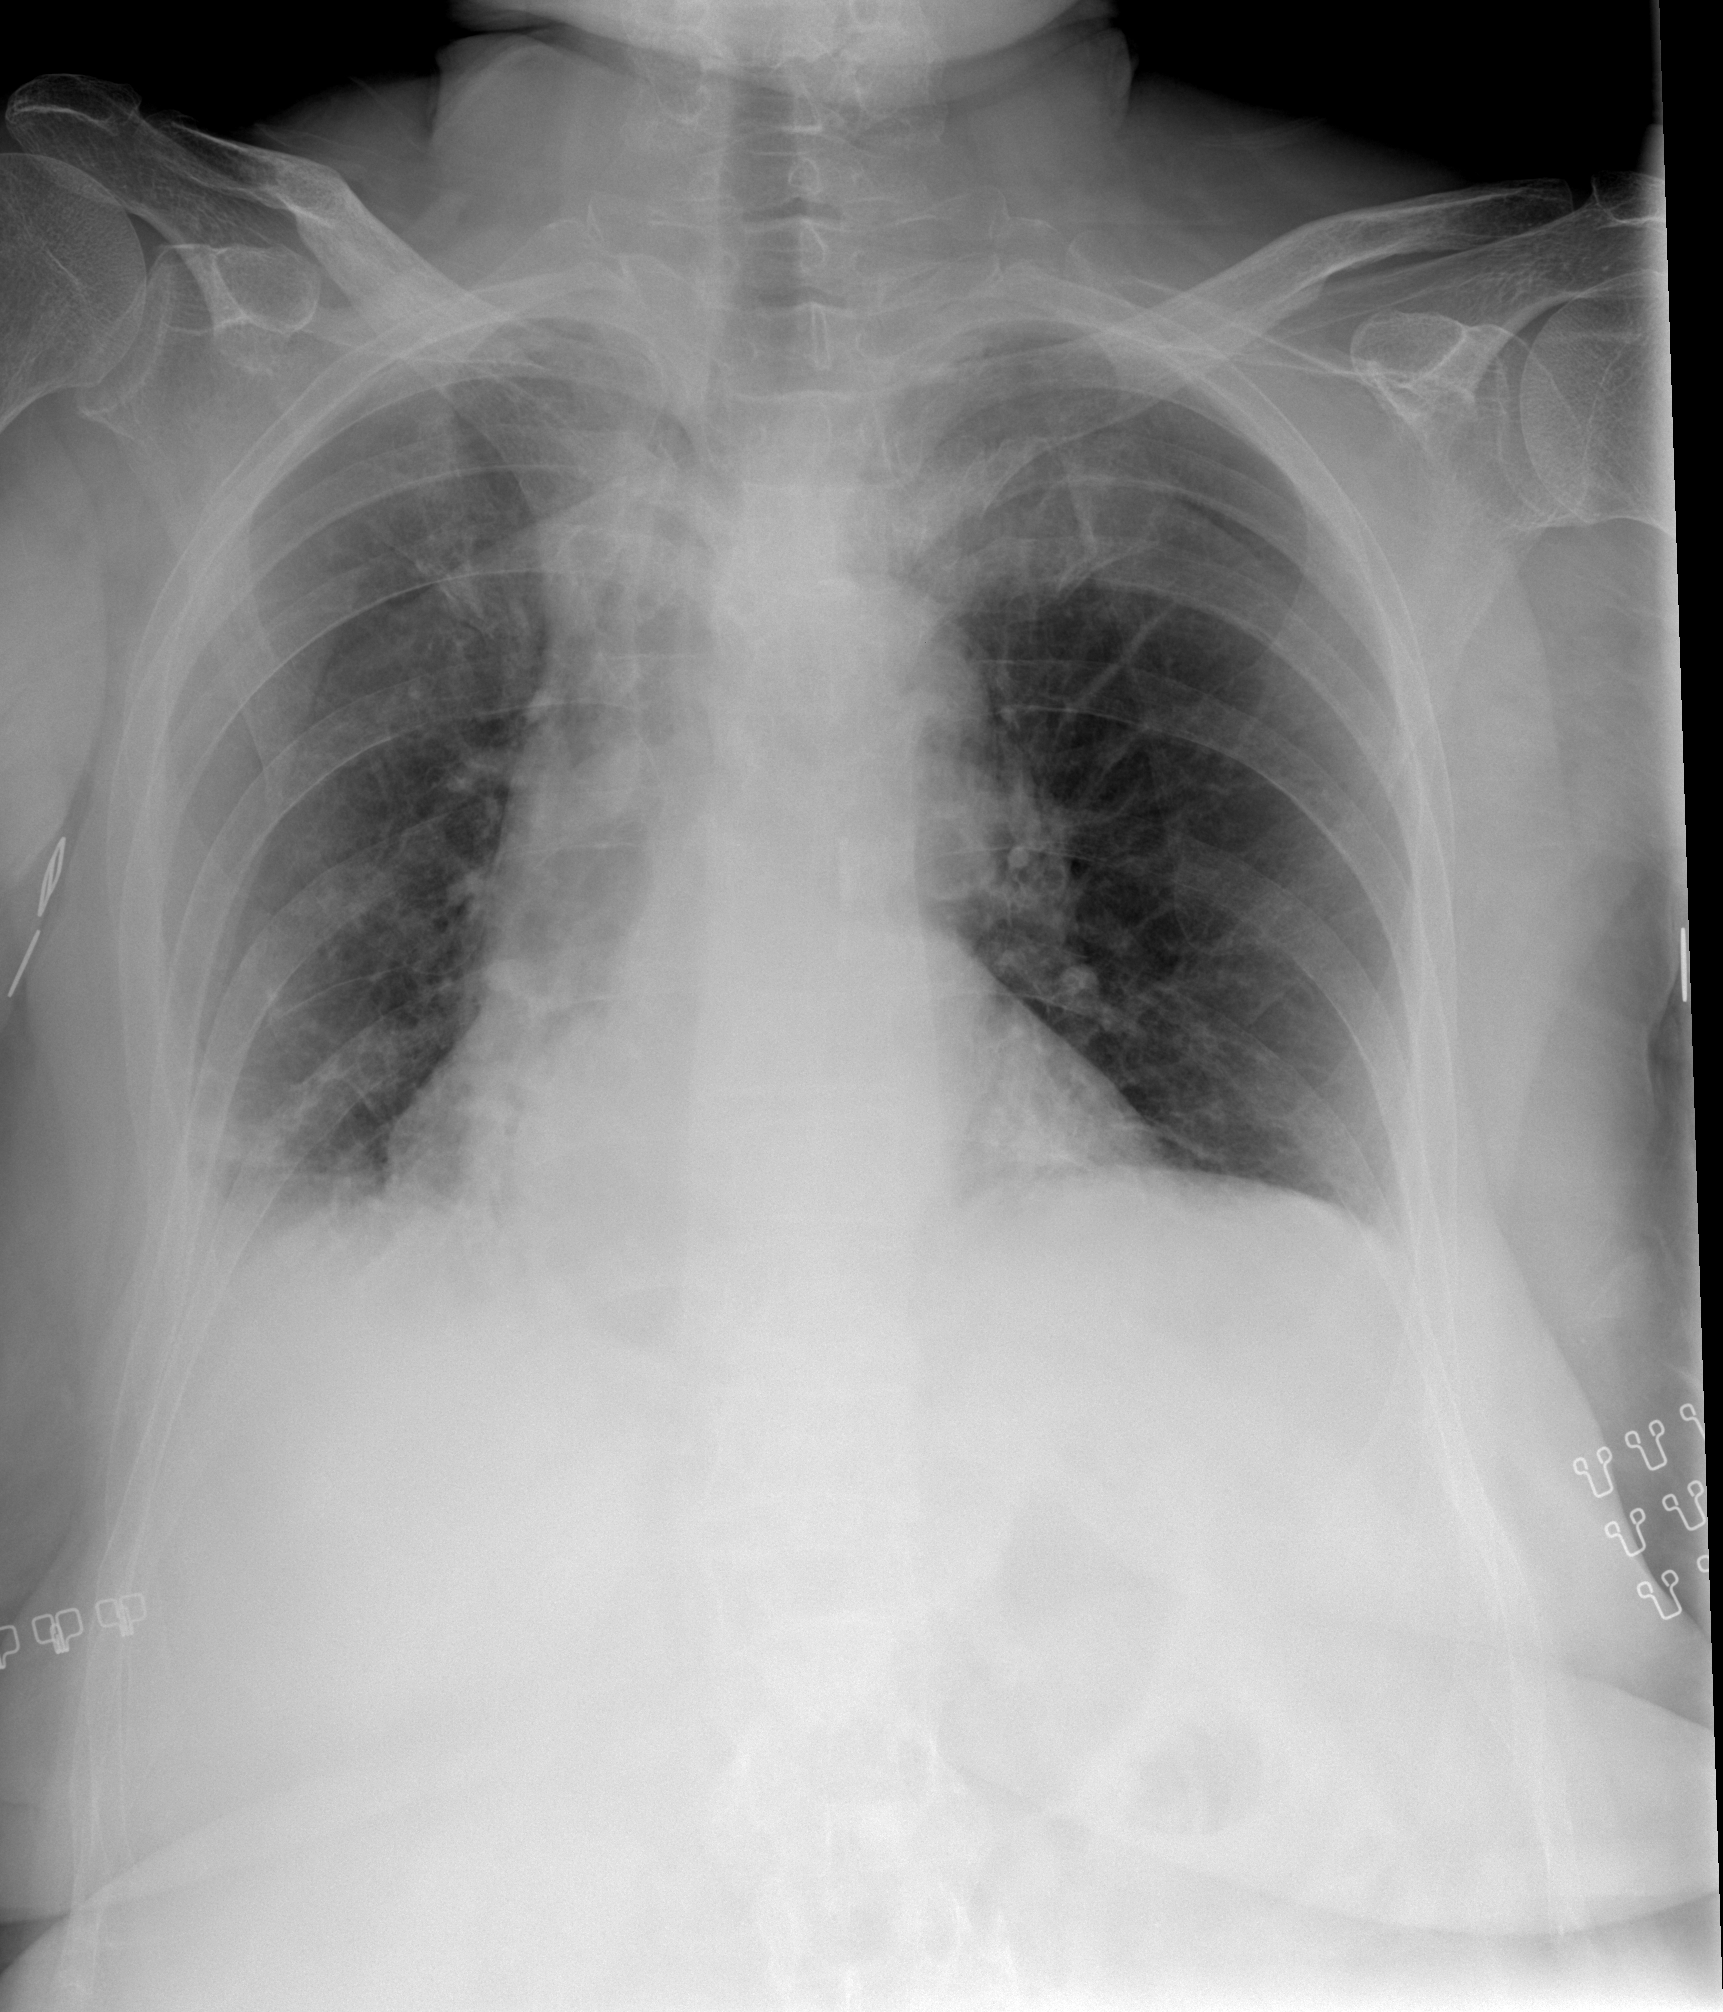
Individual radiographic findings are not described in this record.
Examination: chest radiograph, single AP view.
A nasopharyngeal swab did not detect SARS-CoV-2 in this patient.
The examination was classed as showing a radiological finding.